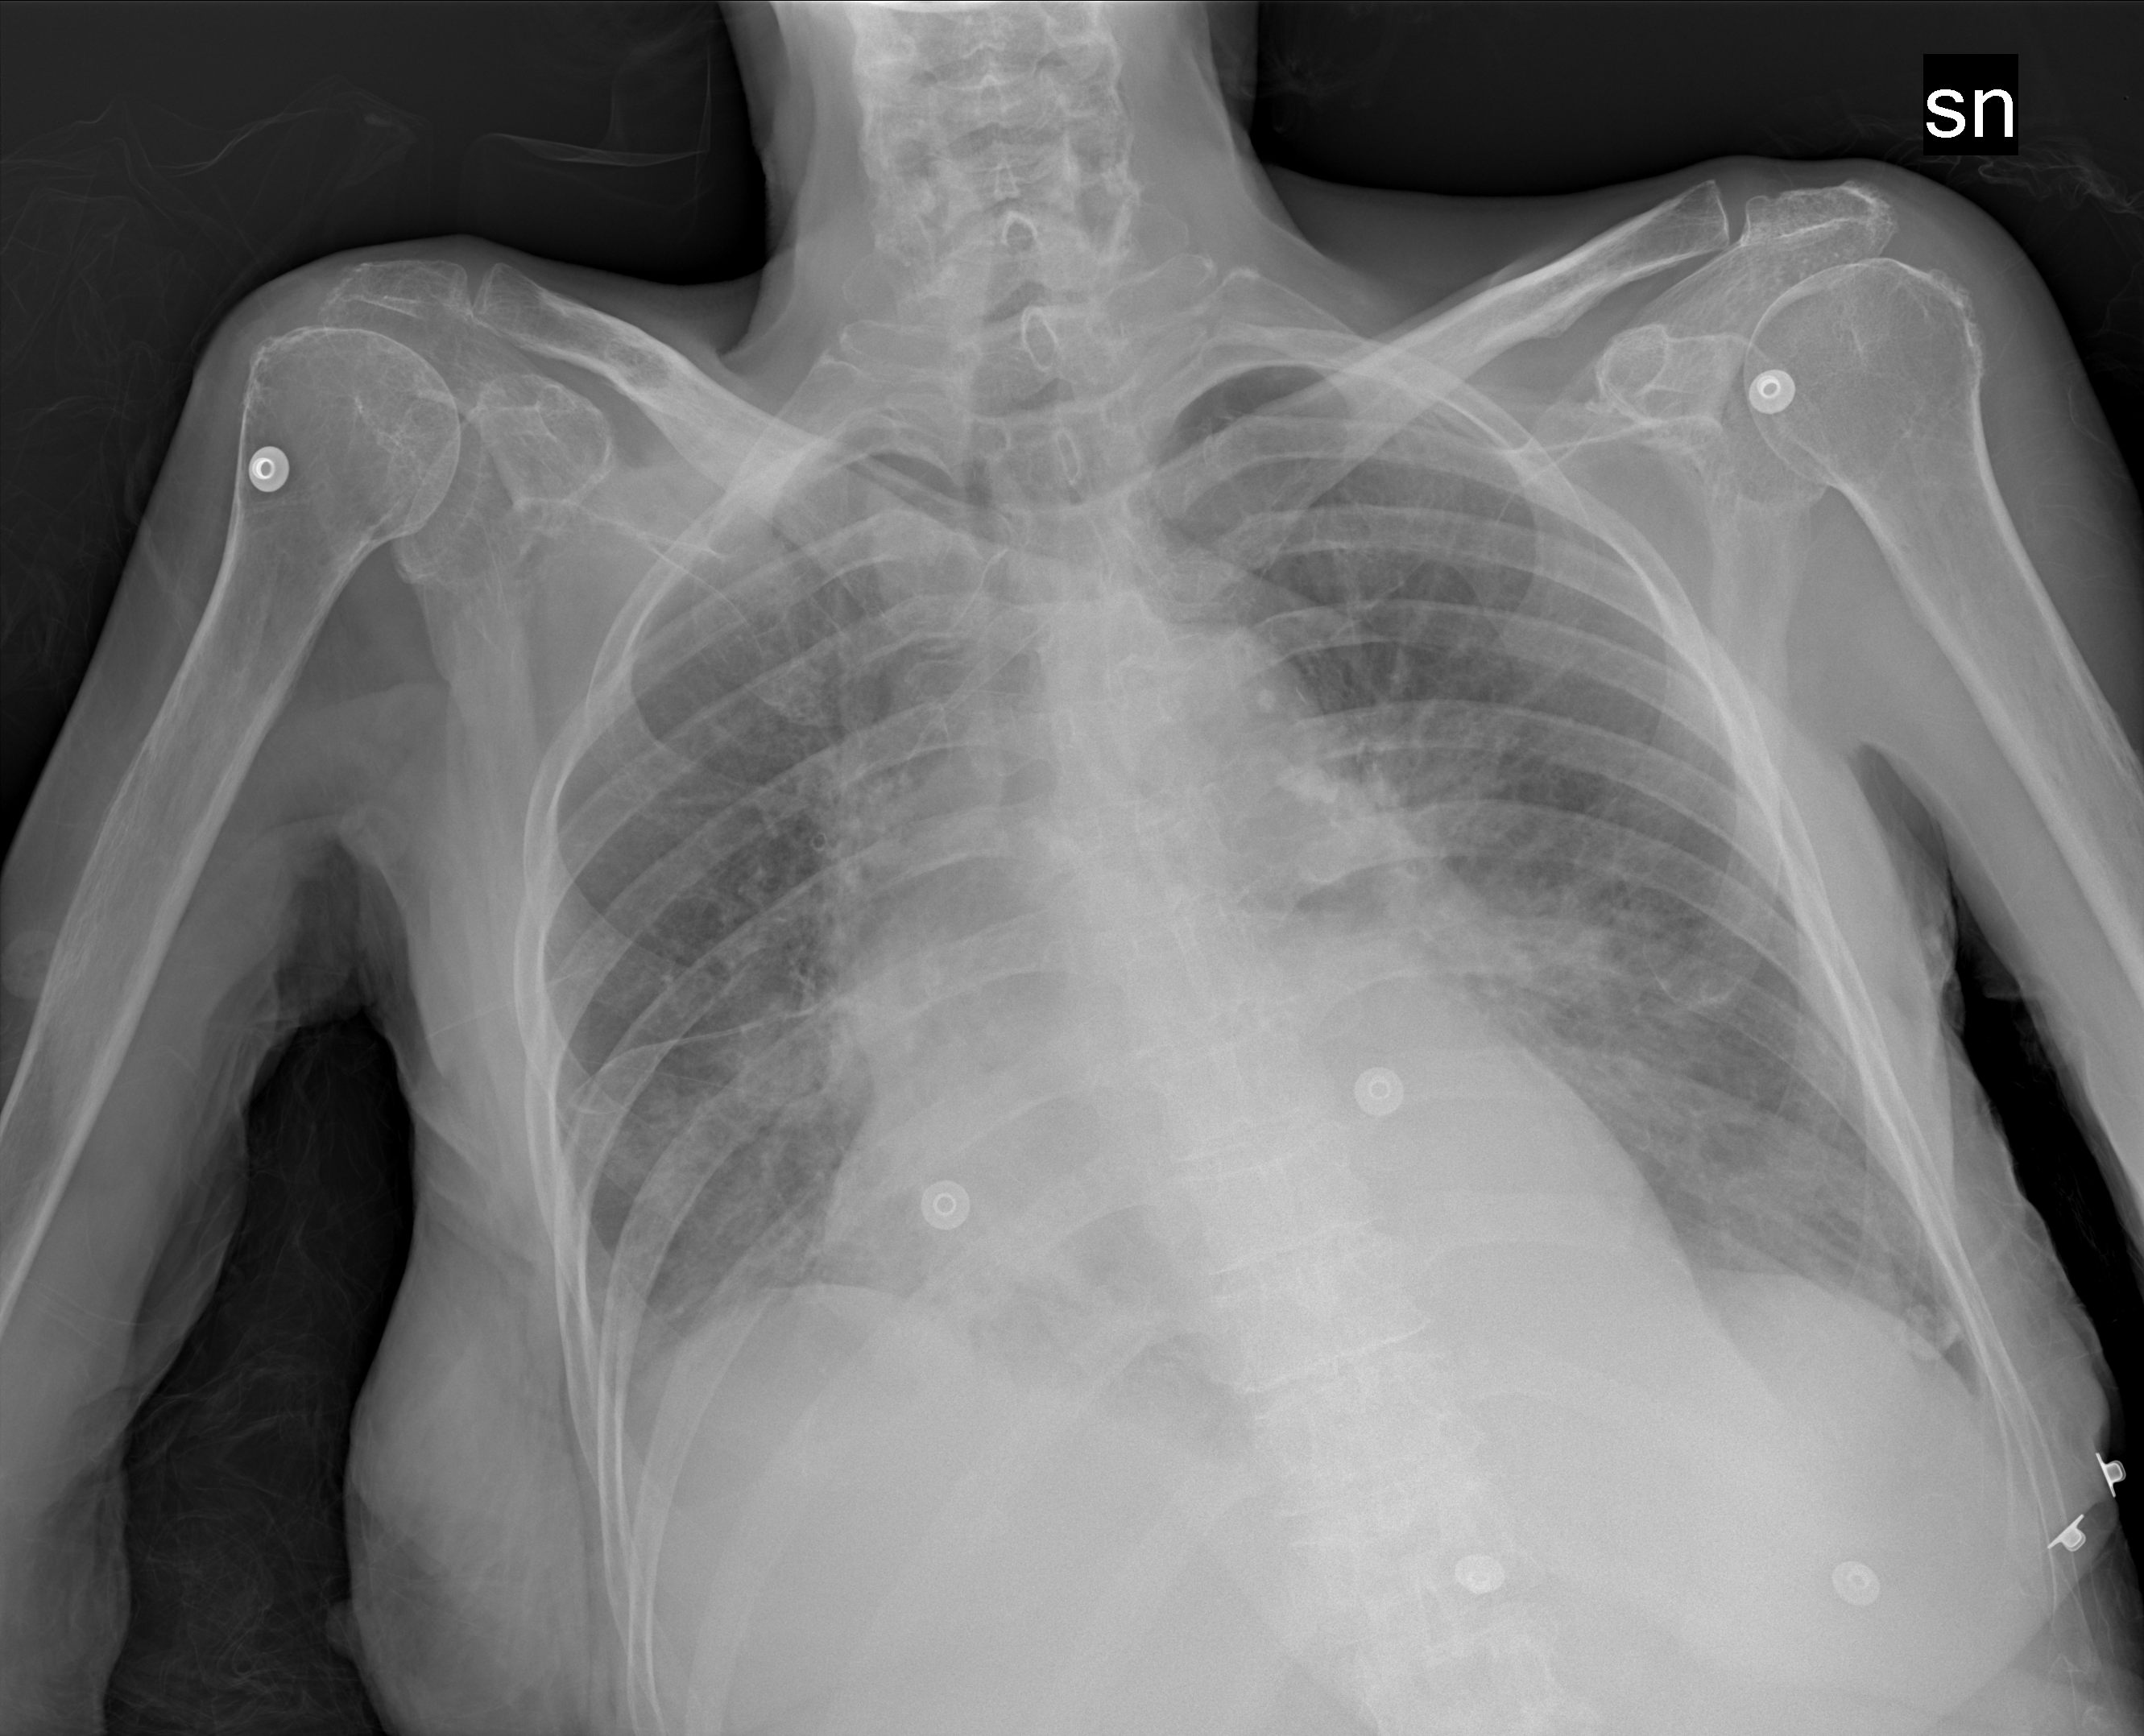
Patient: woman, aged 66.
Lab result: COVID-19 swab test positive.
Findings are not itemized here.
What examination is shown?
This is a chest radiograph in the AP (anteroposterior) projection.
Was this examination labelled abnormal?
Yes. Radiologists recorded an abnormal finding.